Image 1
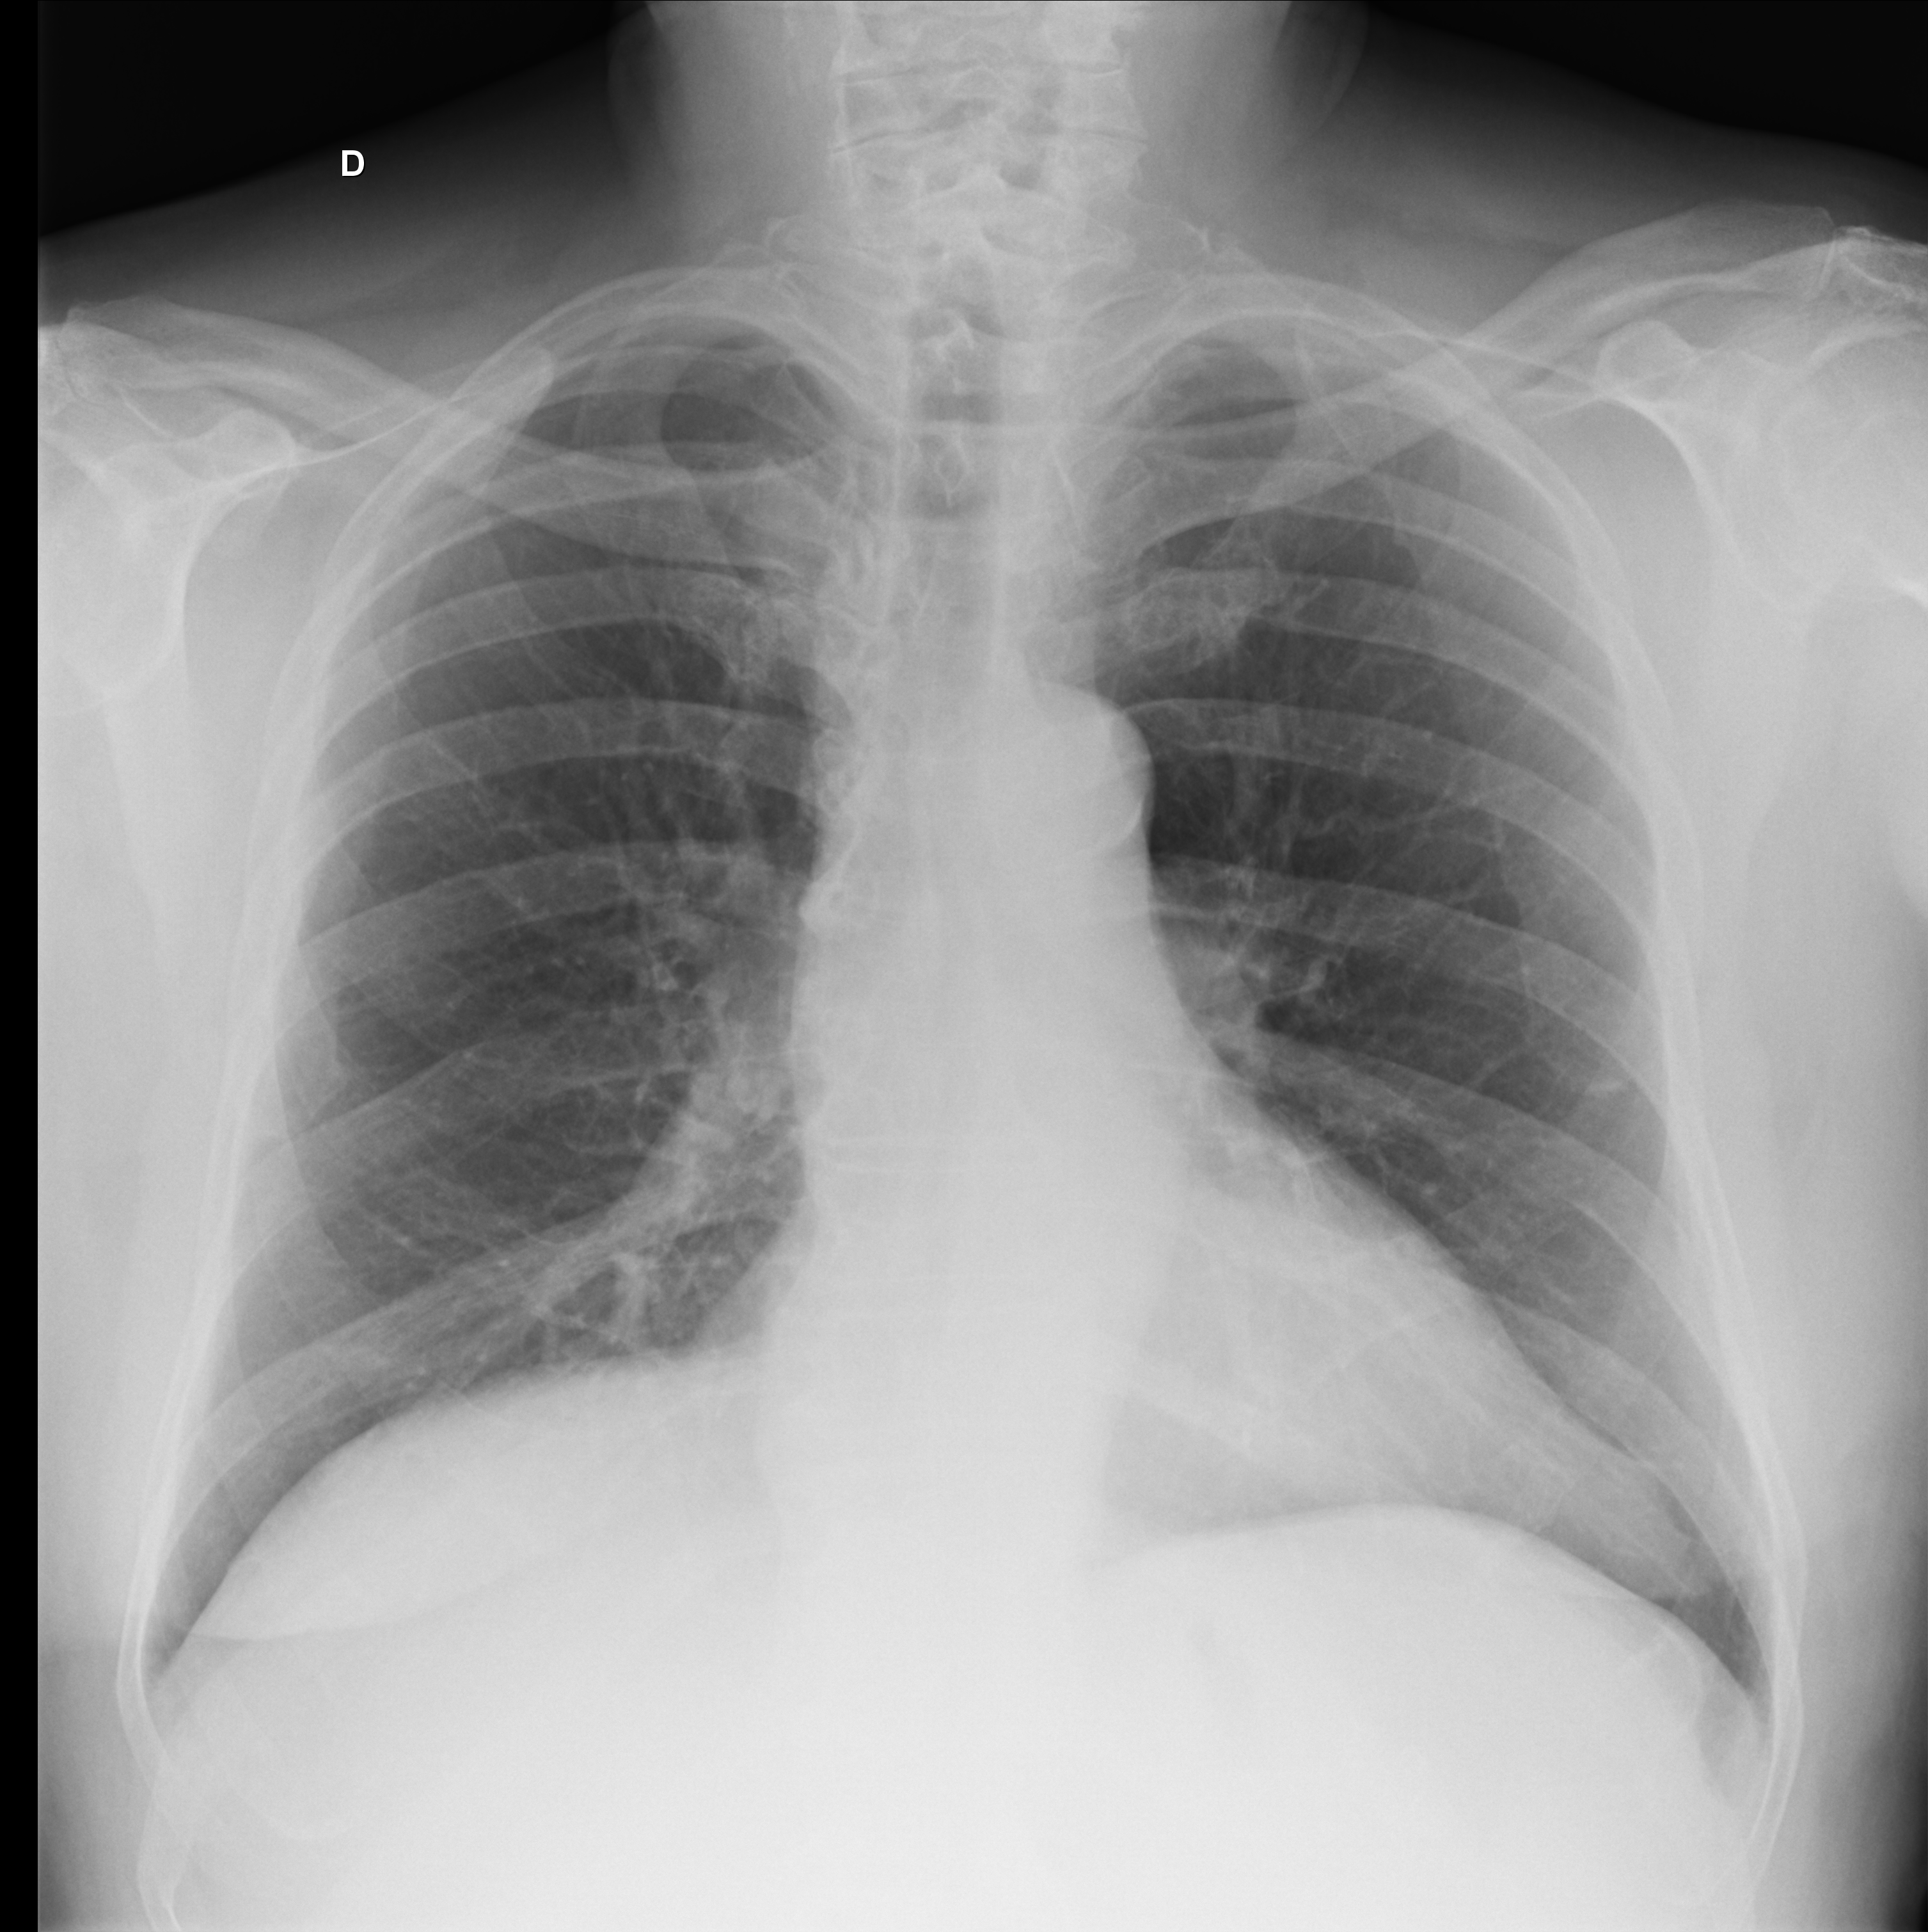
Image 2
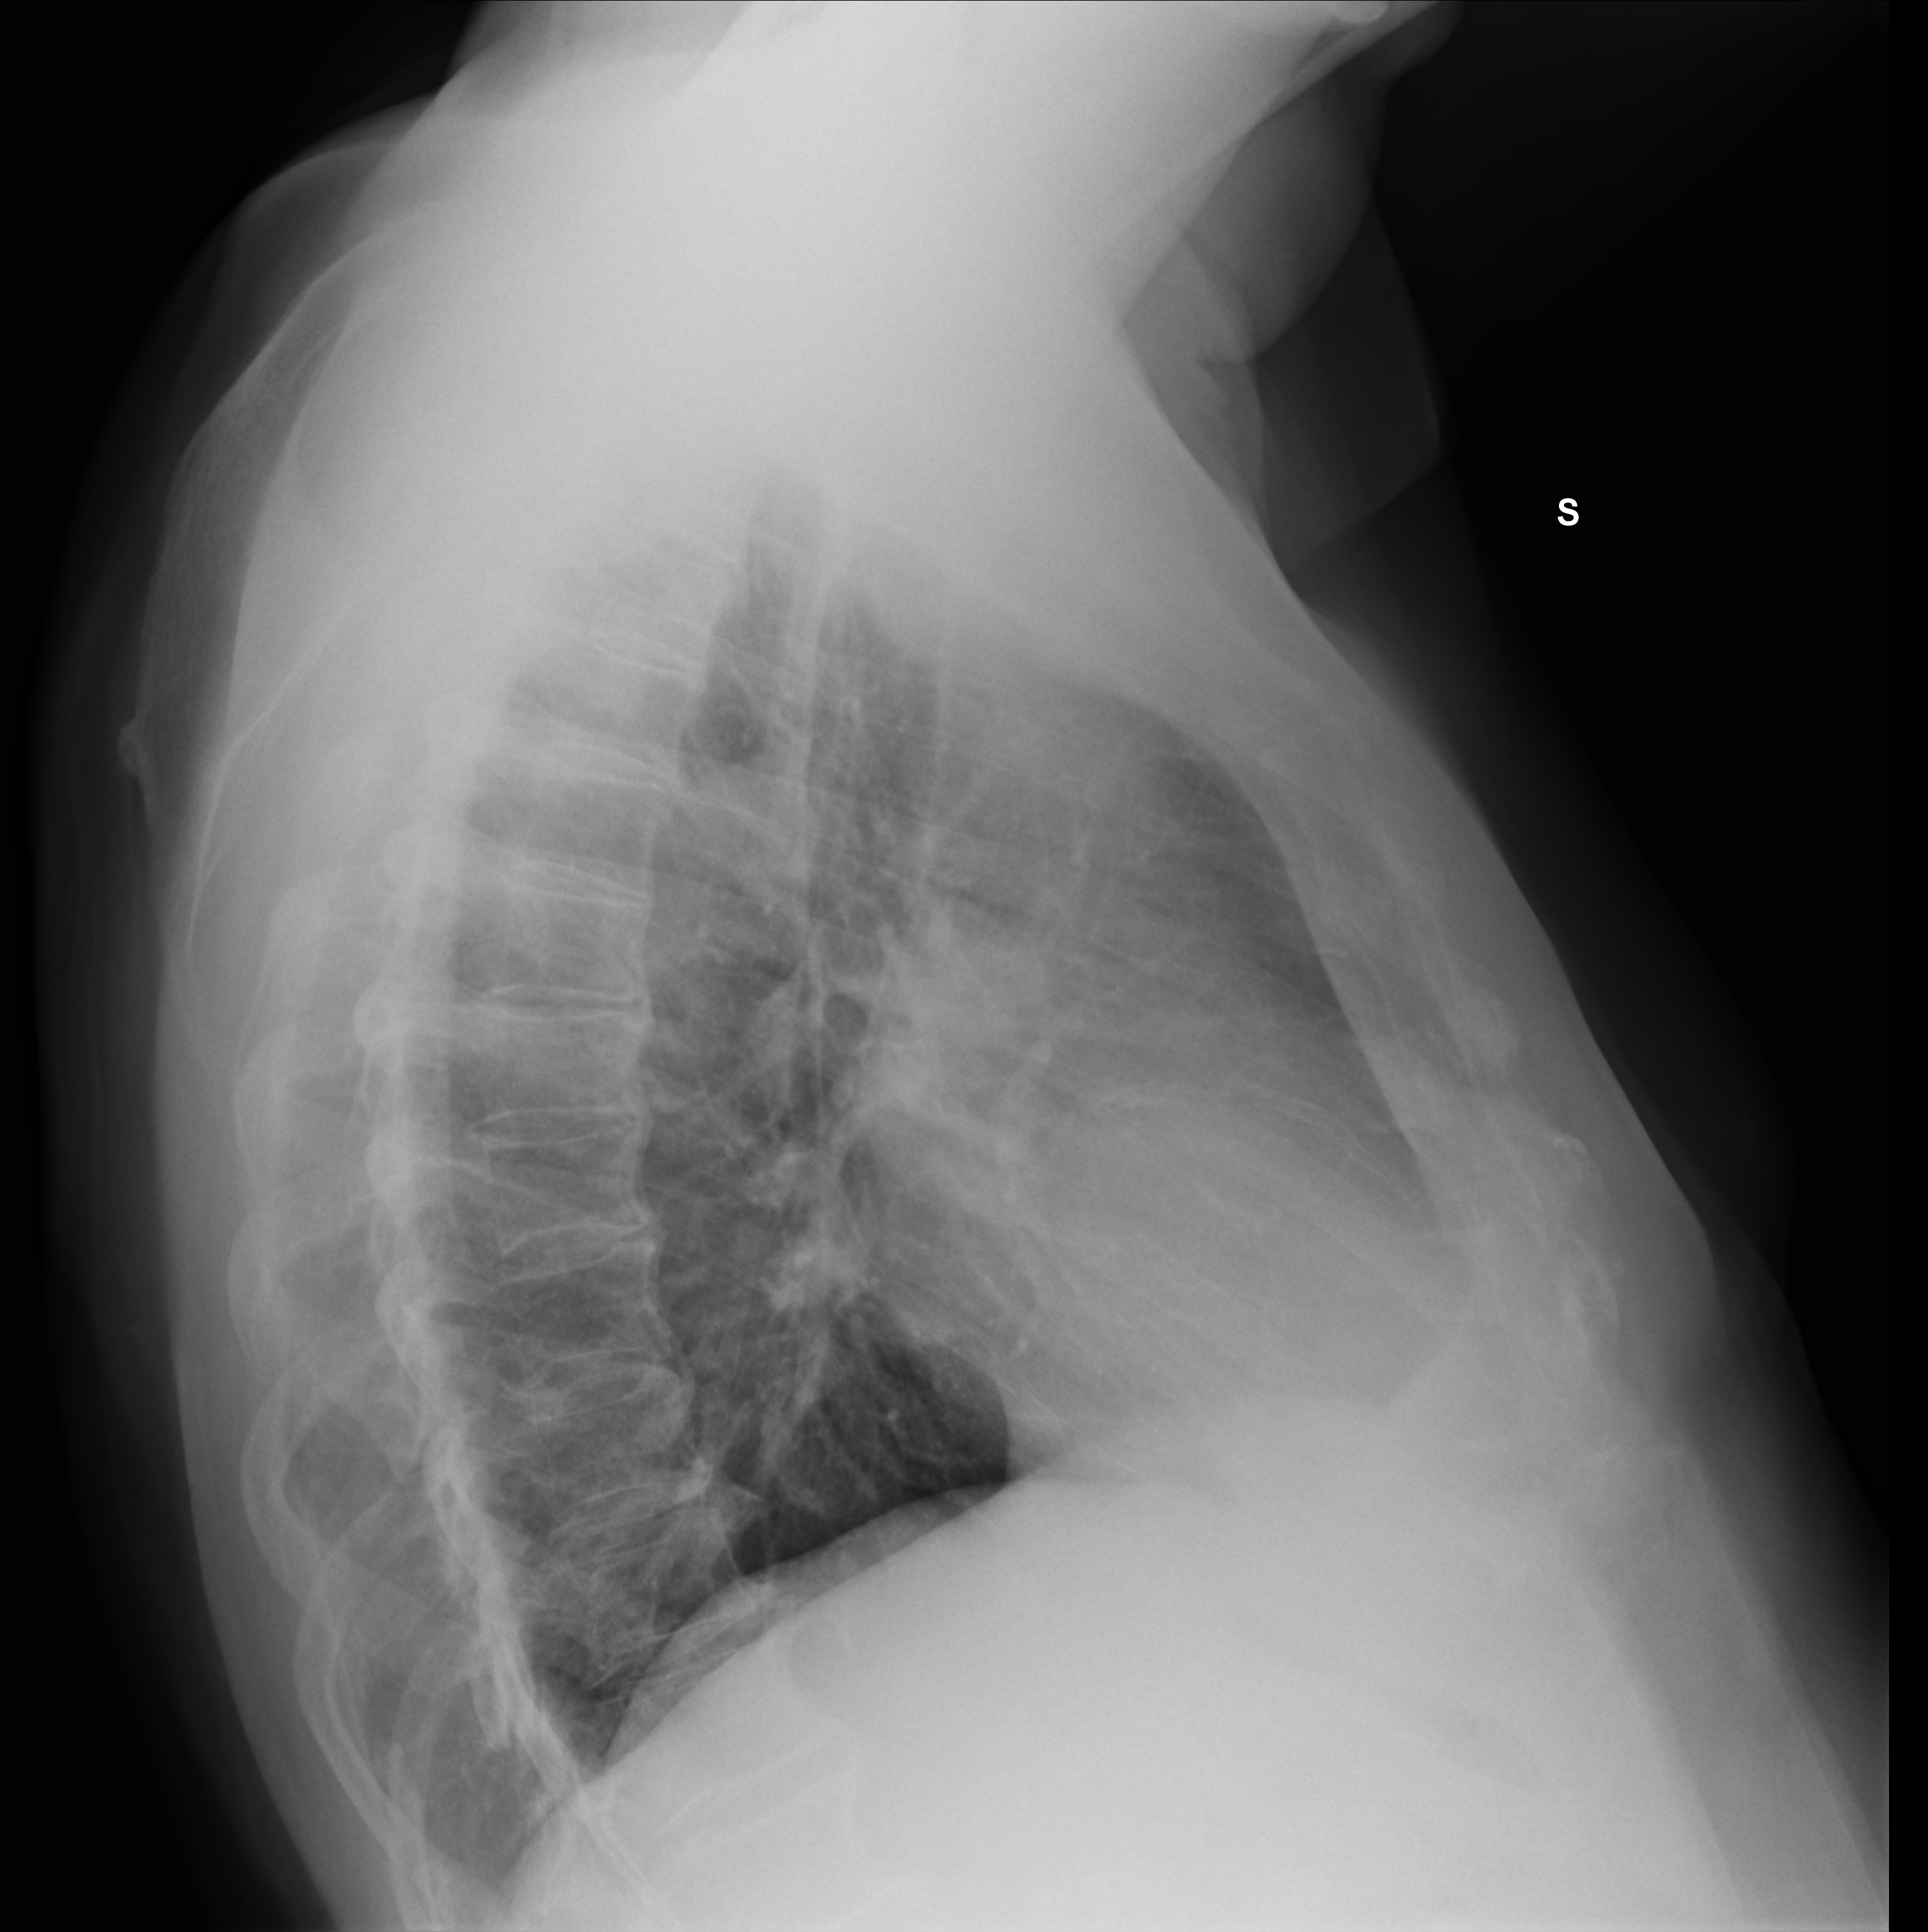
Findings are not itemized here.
Chest radiographs from one examination: PA (Image 1), lateral (Image 2).
The patient's COVID-19 swab test came back negative.
The examination was labelled as showing no apparent lung abnormality.